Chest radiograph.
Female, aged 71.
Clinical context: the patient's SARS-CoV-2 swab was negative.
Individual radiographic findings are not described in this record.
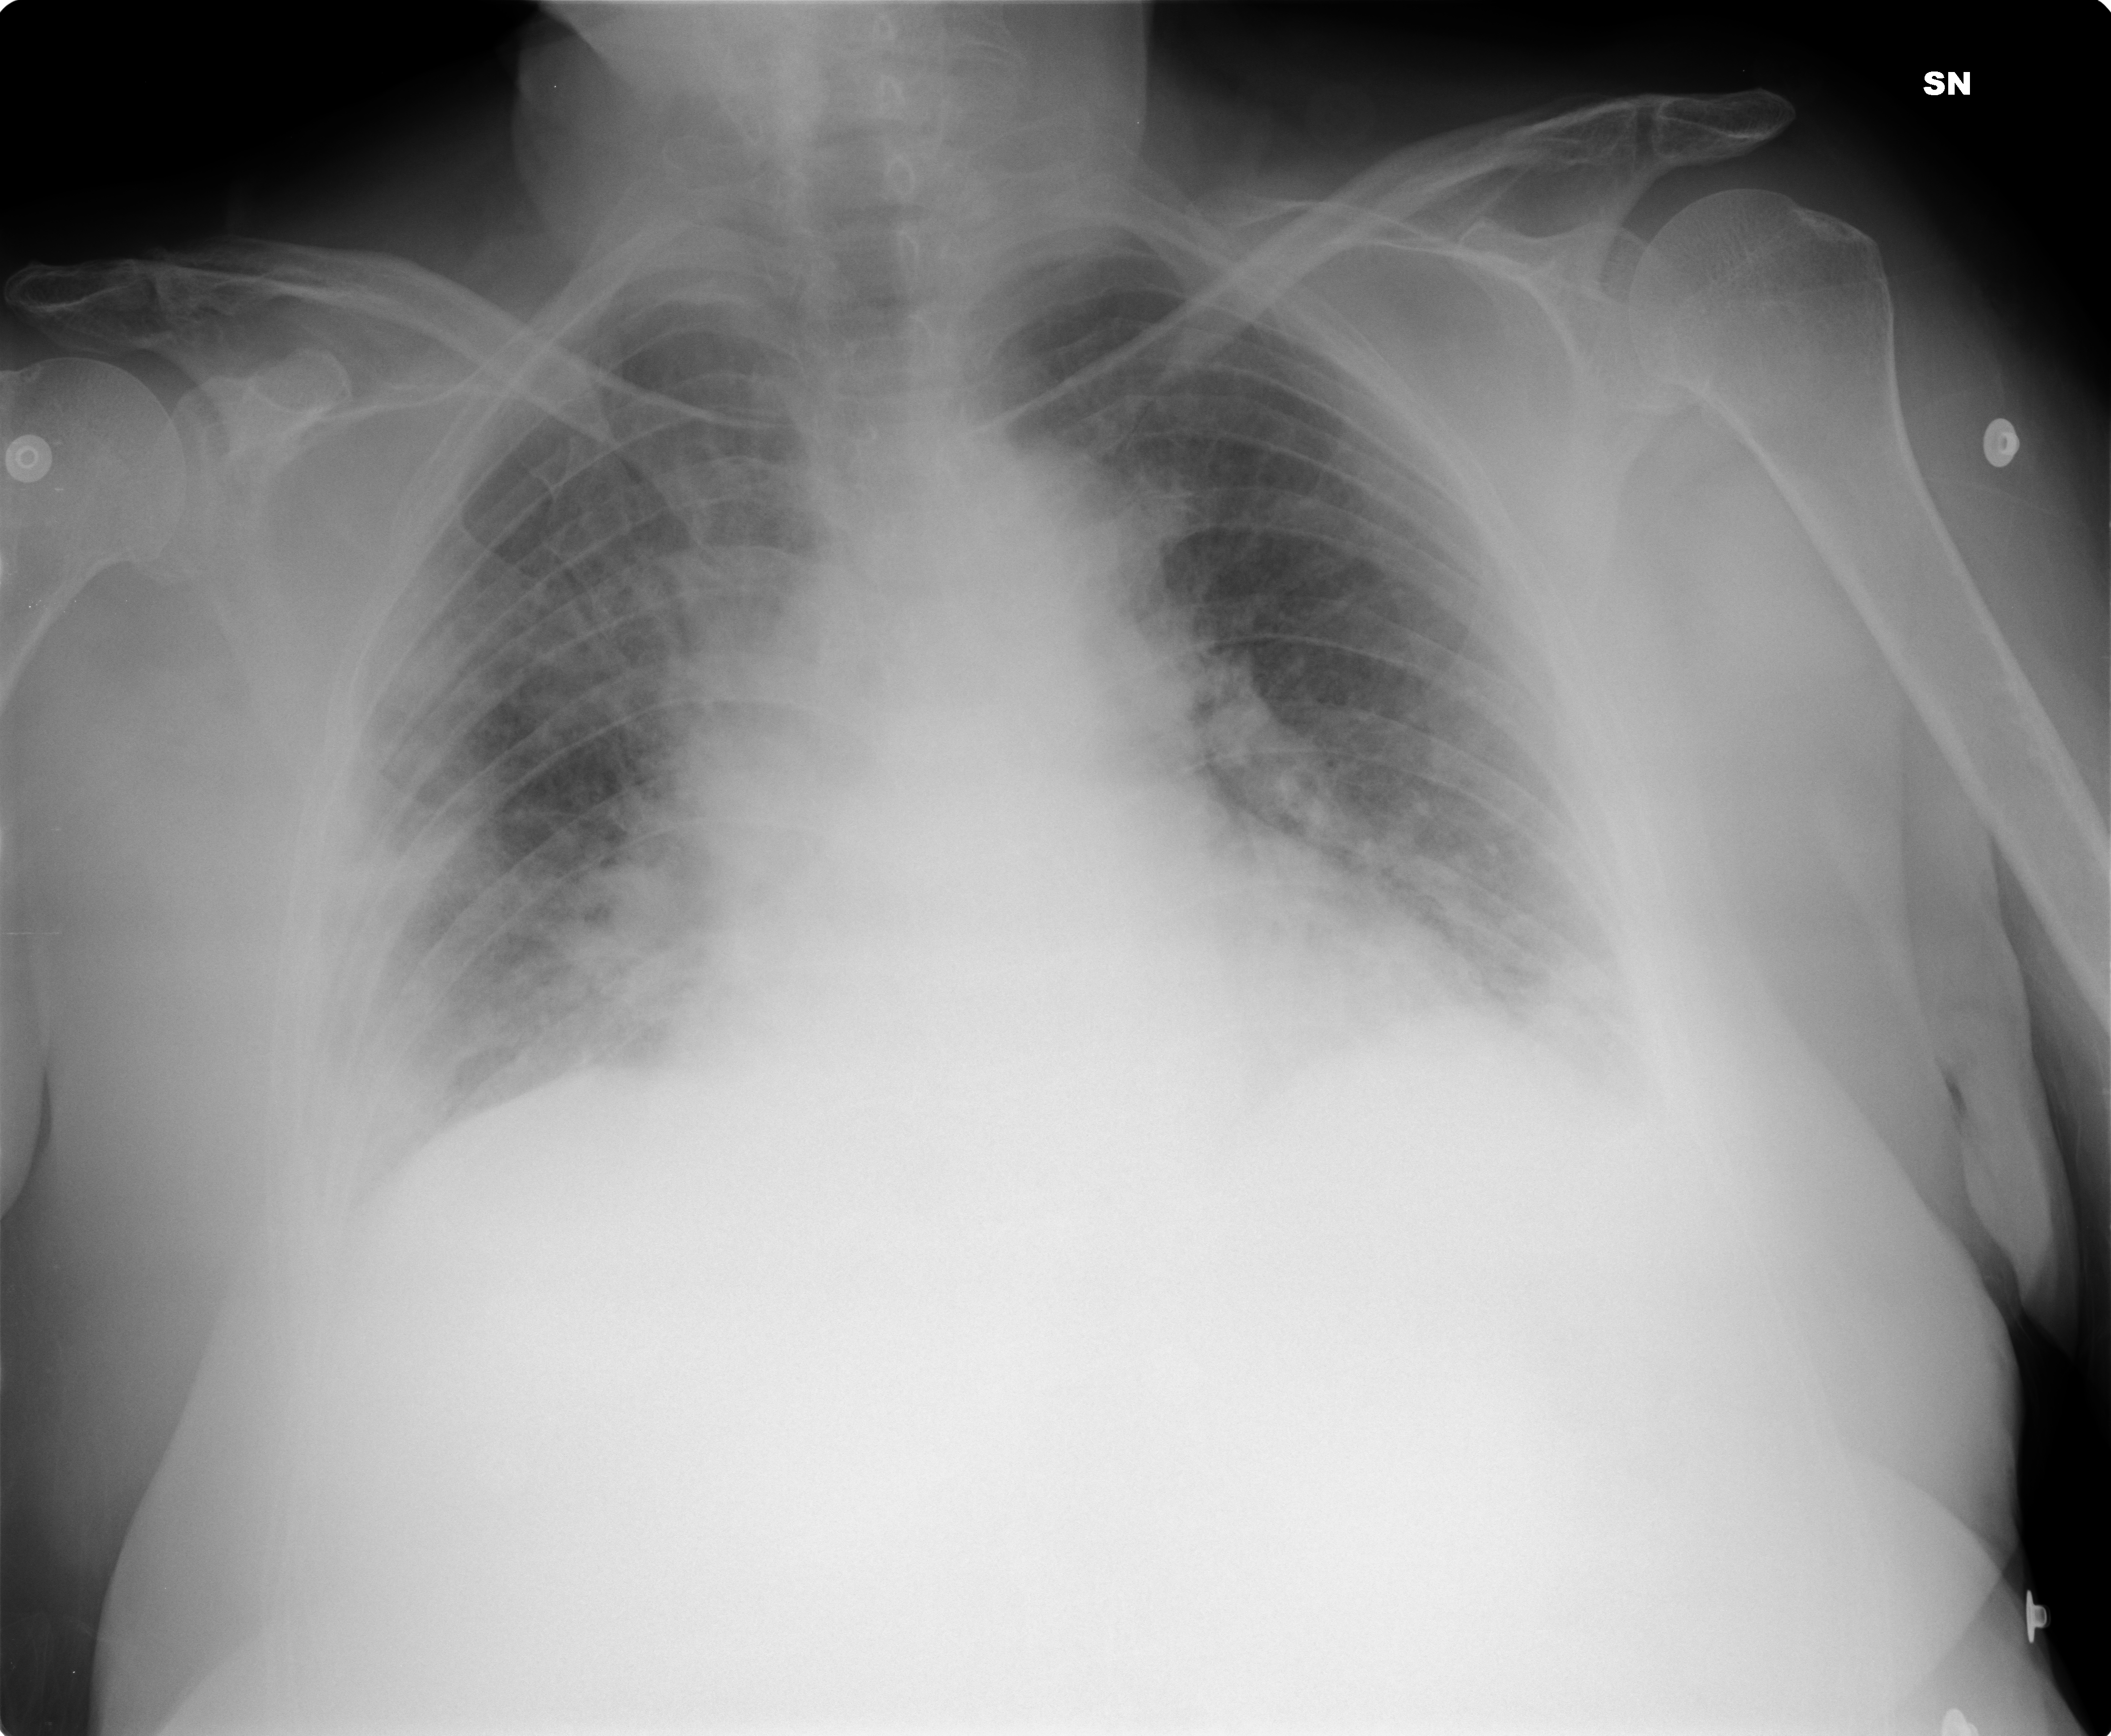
The examination was labelled abnormal by radiologists.